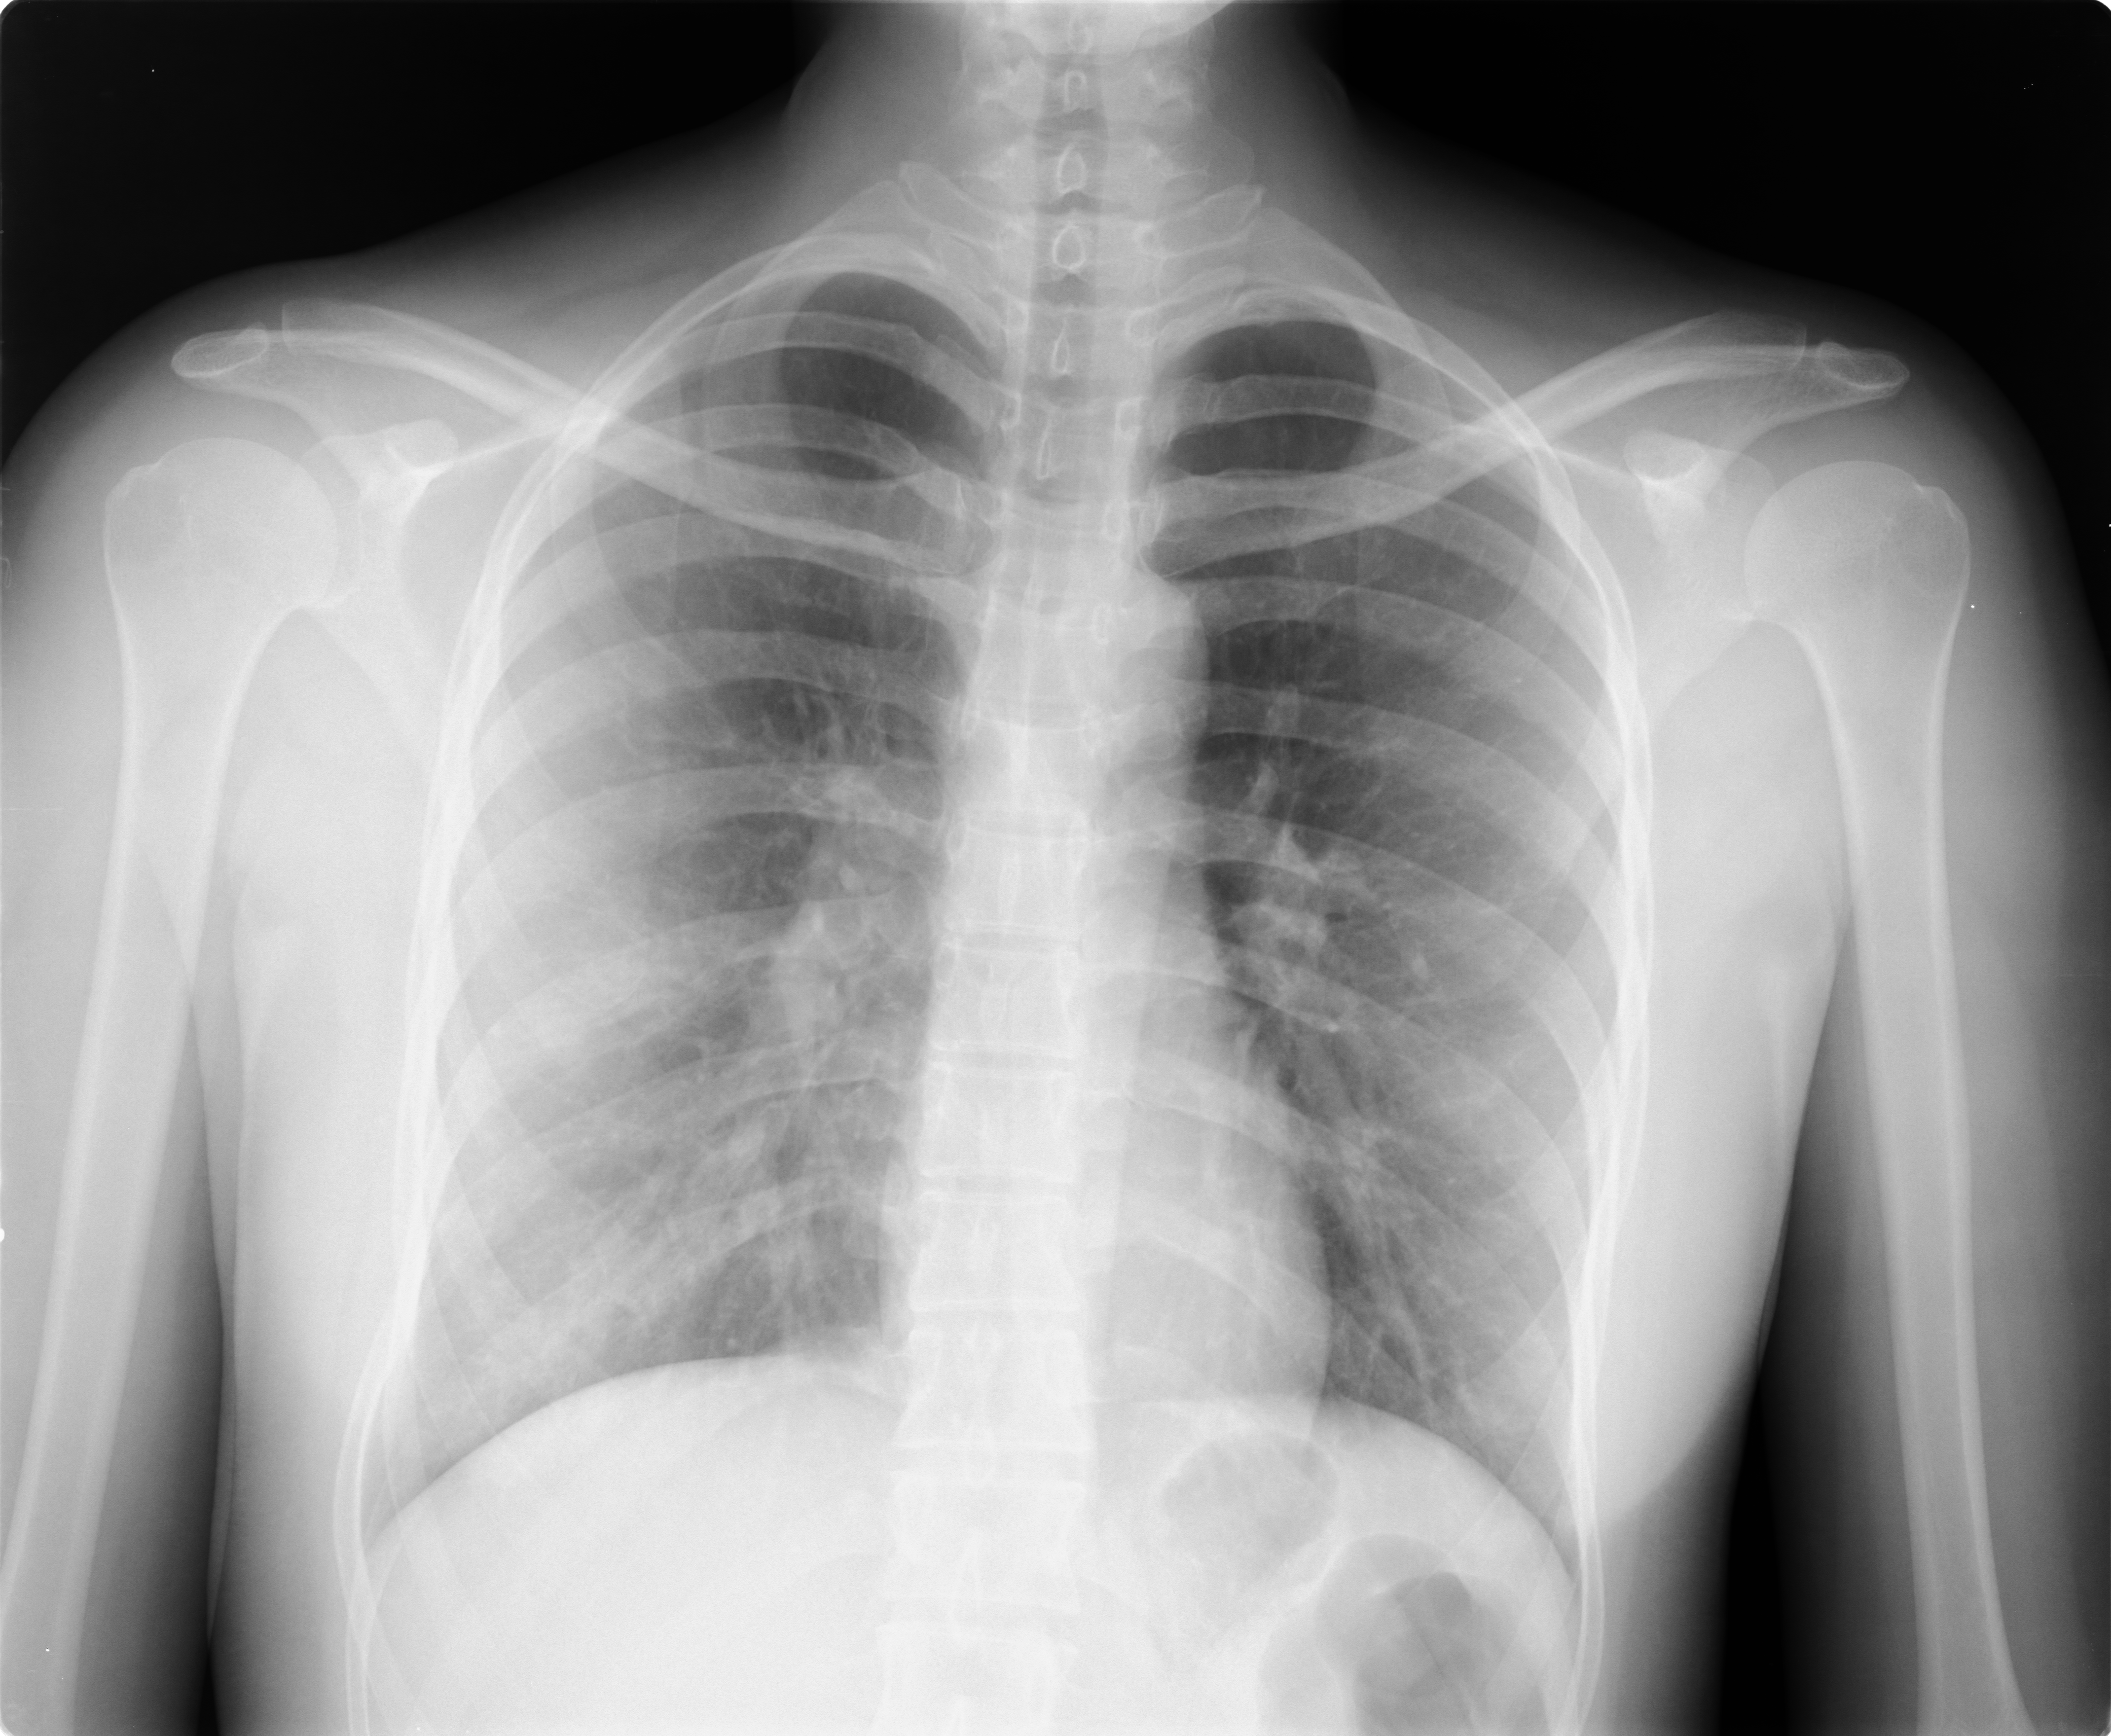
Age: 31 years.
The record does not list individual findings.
Examination: chest X-ray
Sex: female
COVID-19 swab: positive (virus detected)
Radiologist review: abnormal (finding recorded)